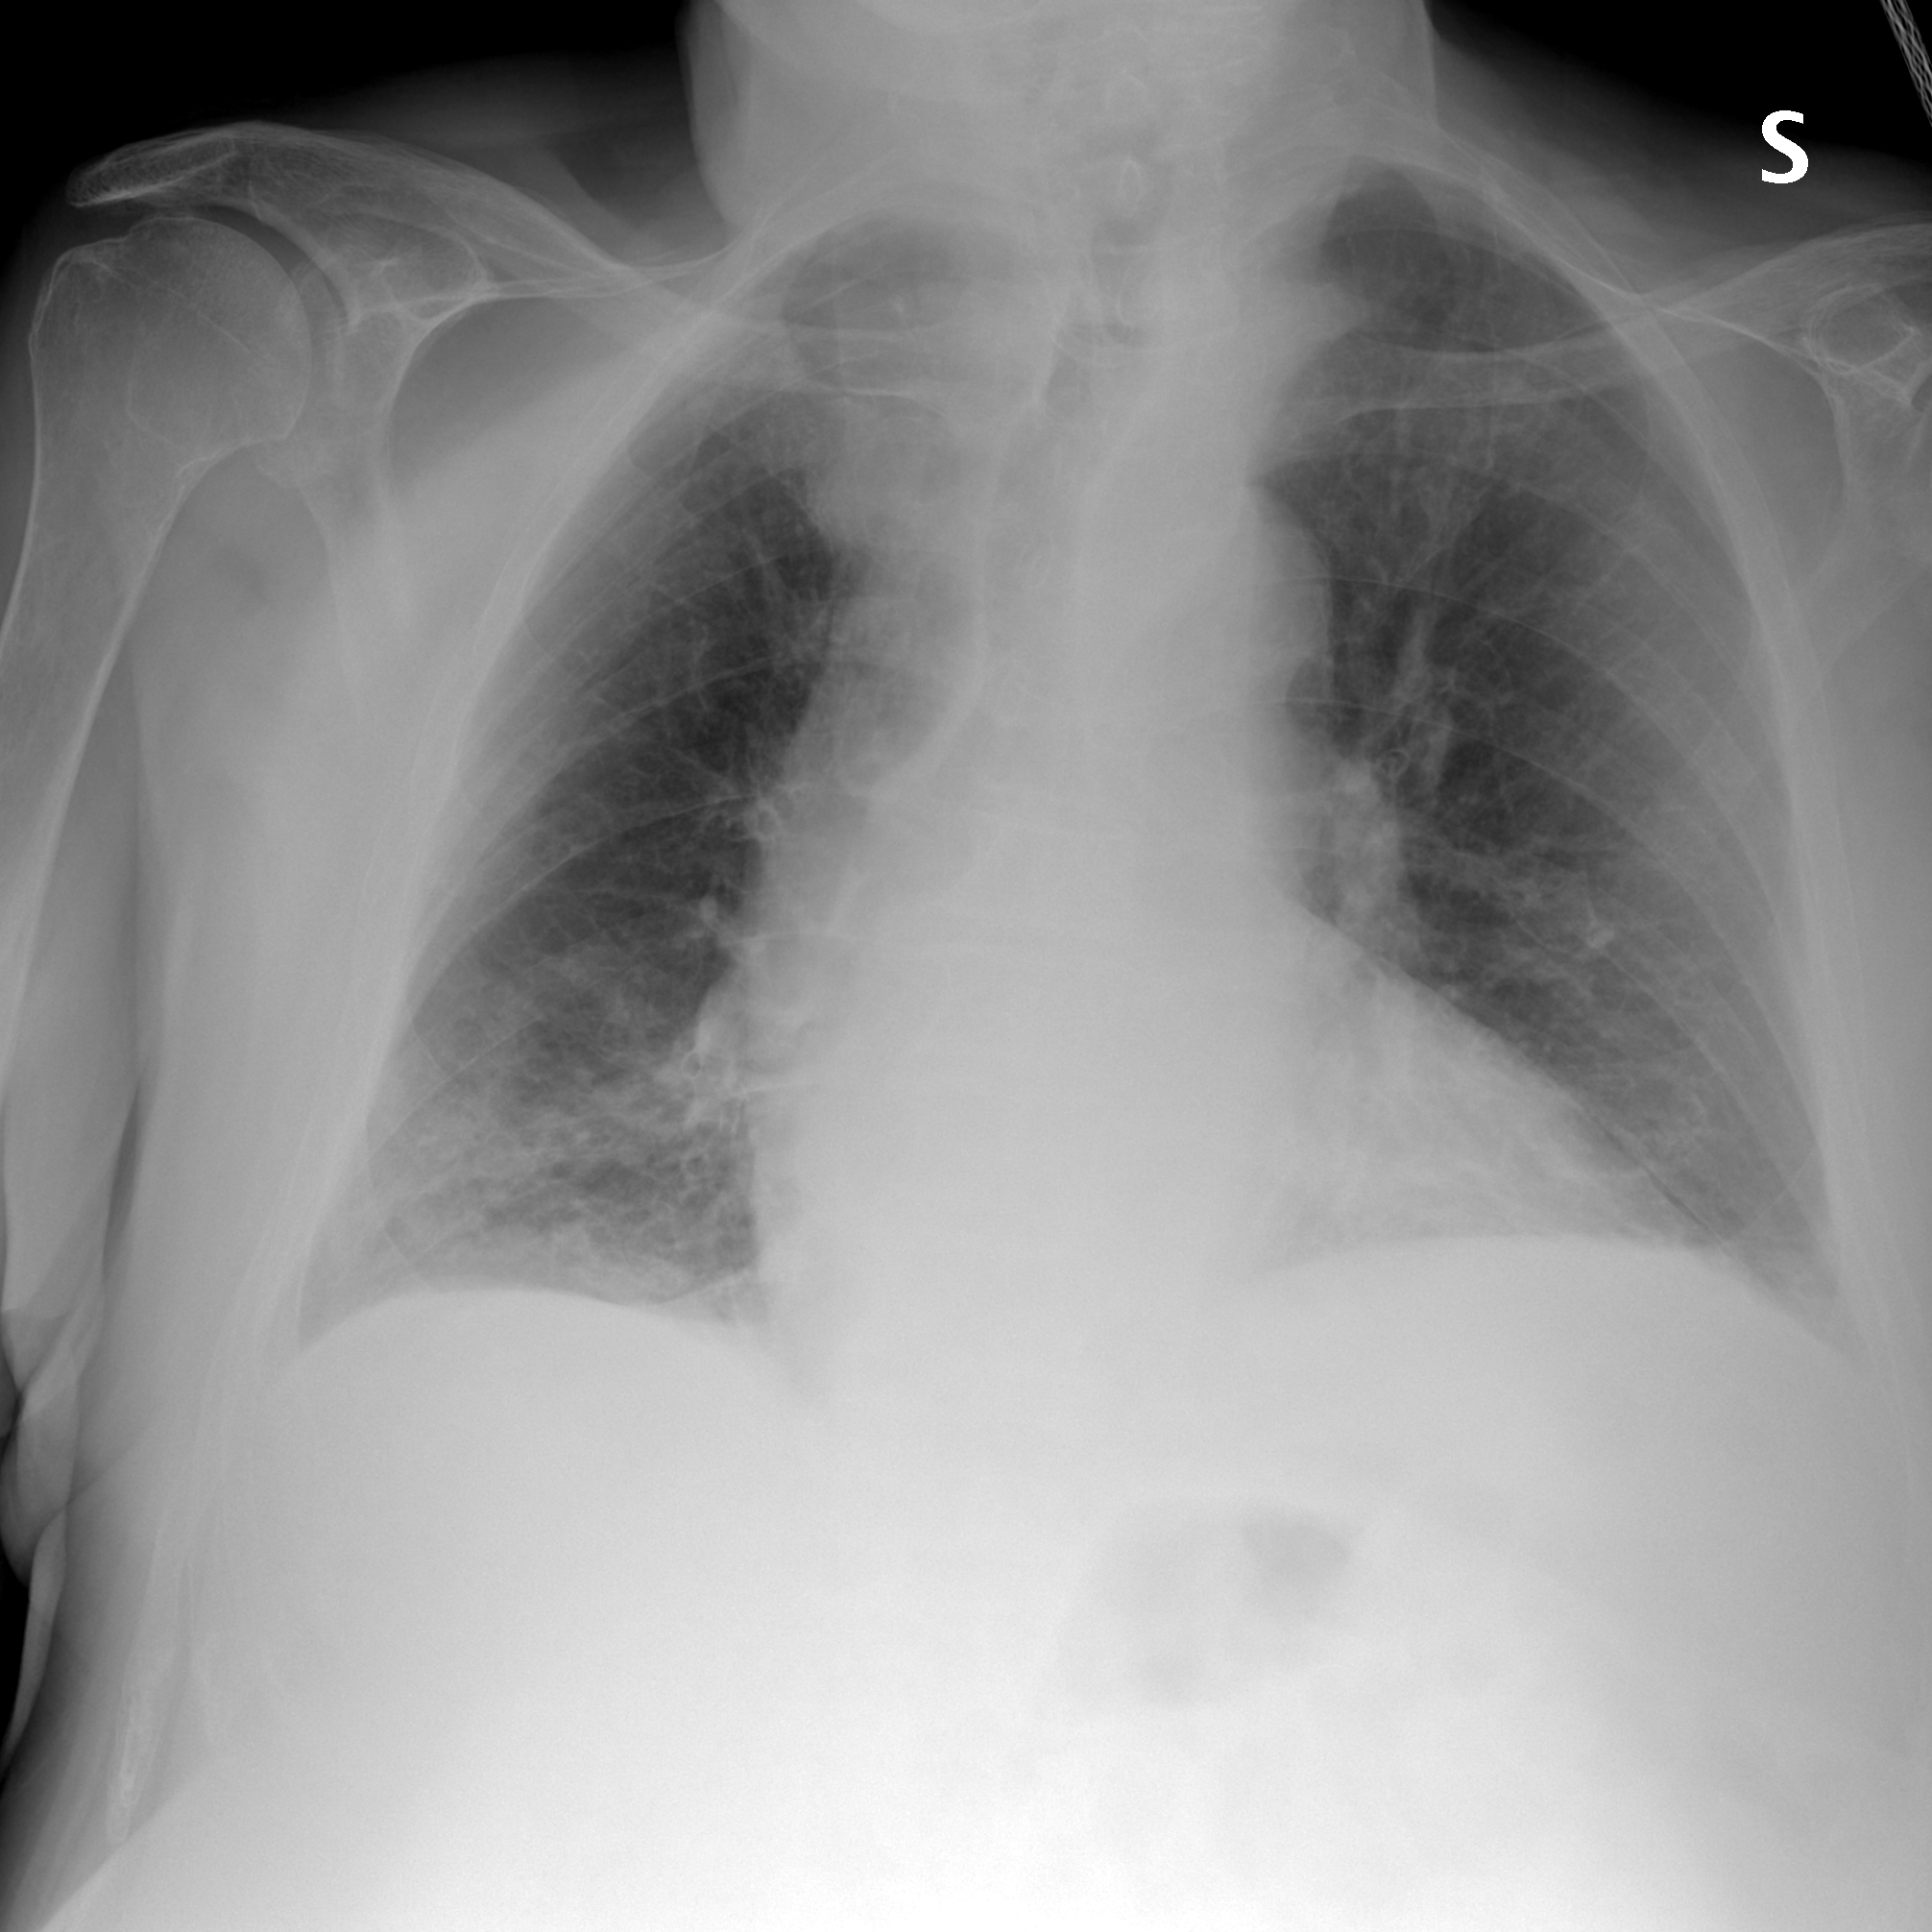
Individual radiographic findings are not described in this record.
{
  "study": "CXR",
  "view": "anteroposterior (AP)",
  "sars_cov_2_swab": "positive (virus detected)"
}